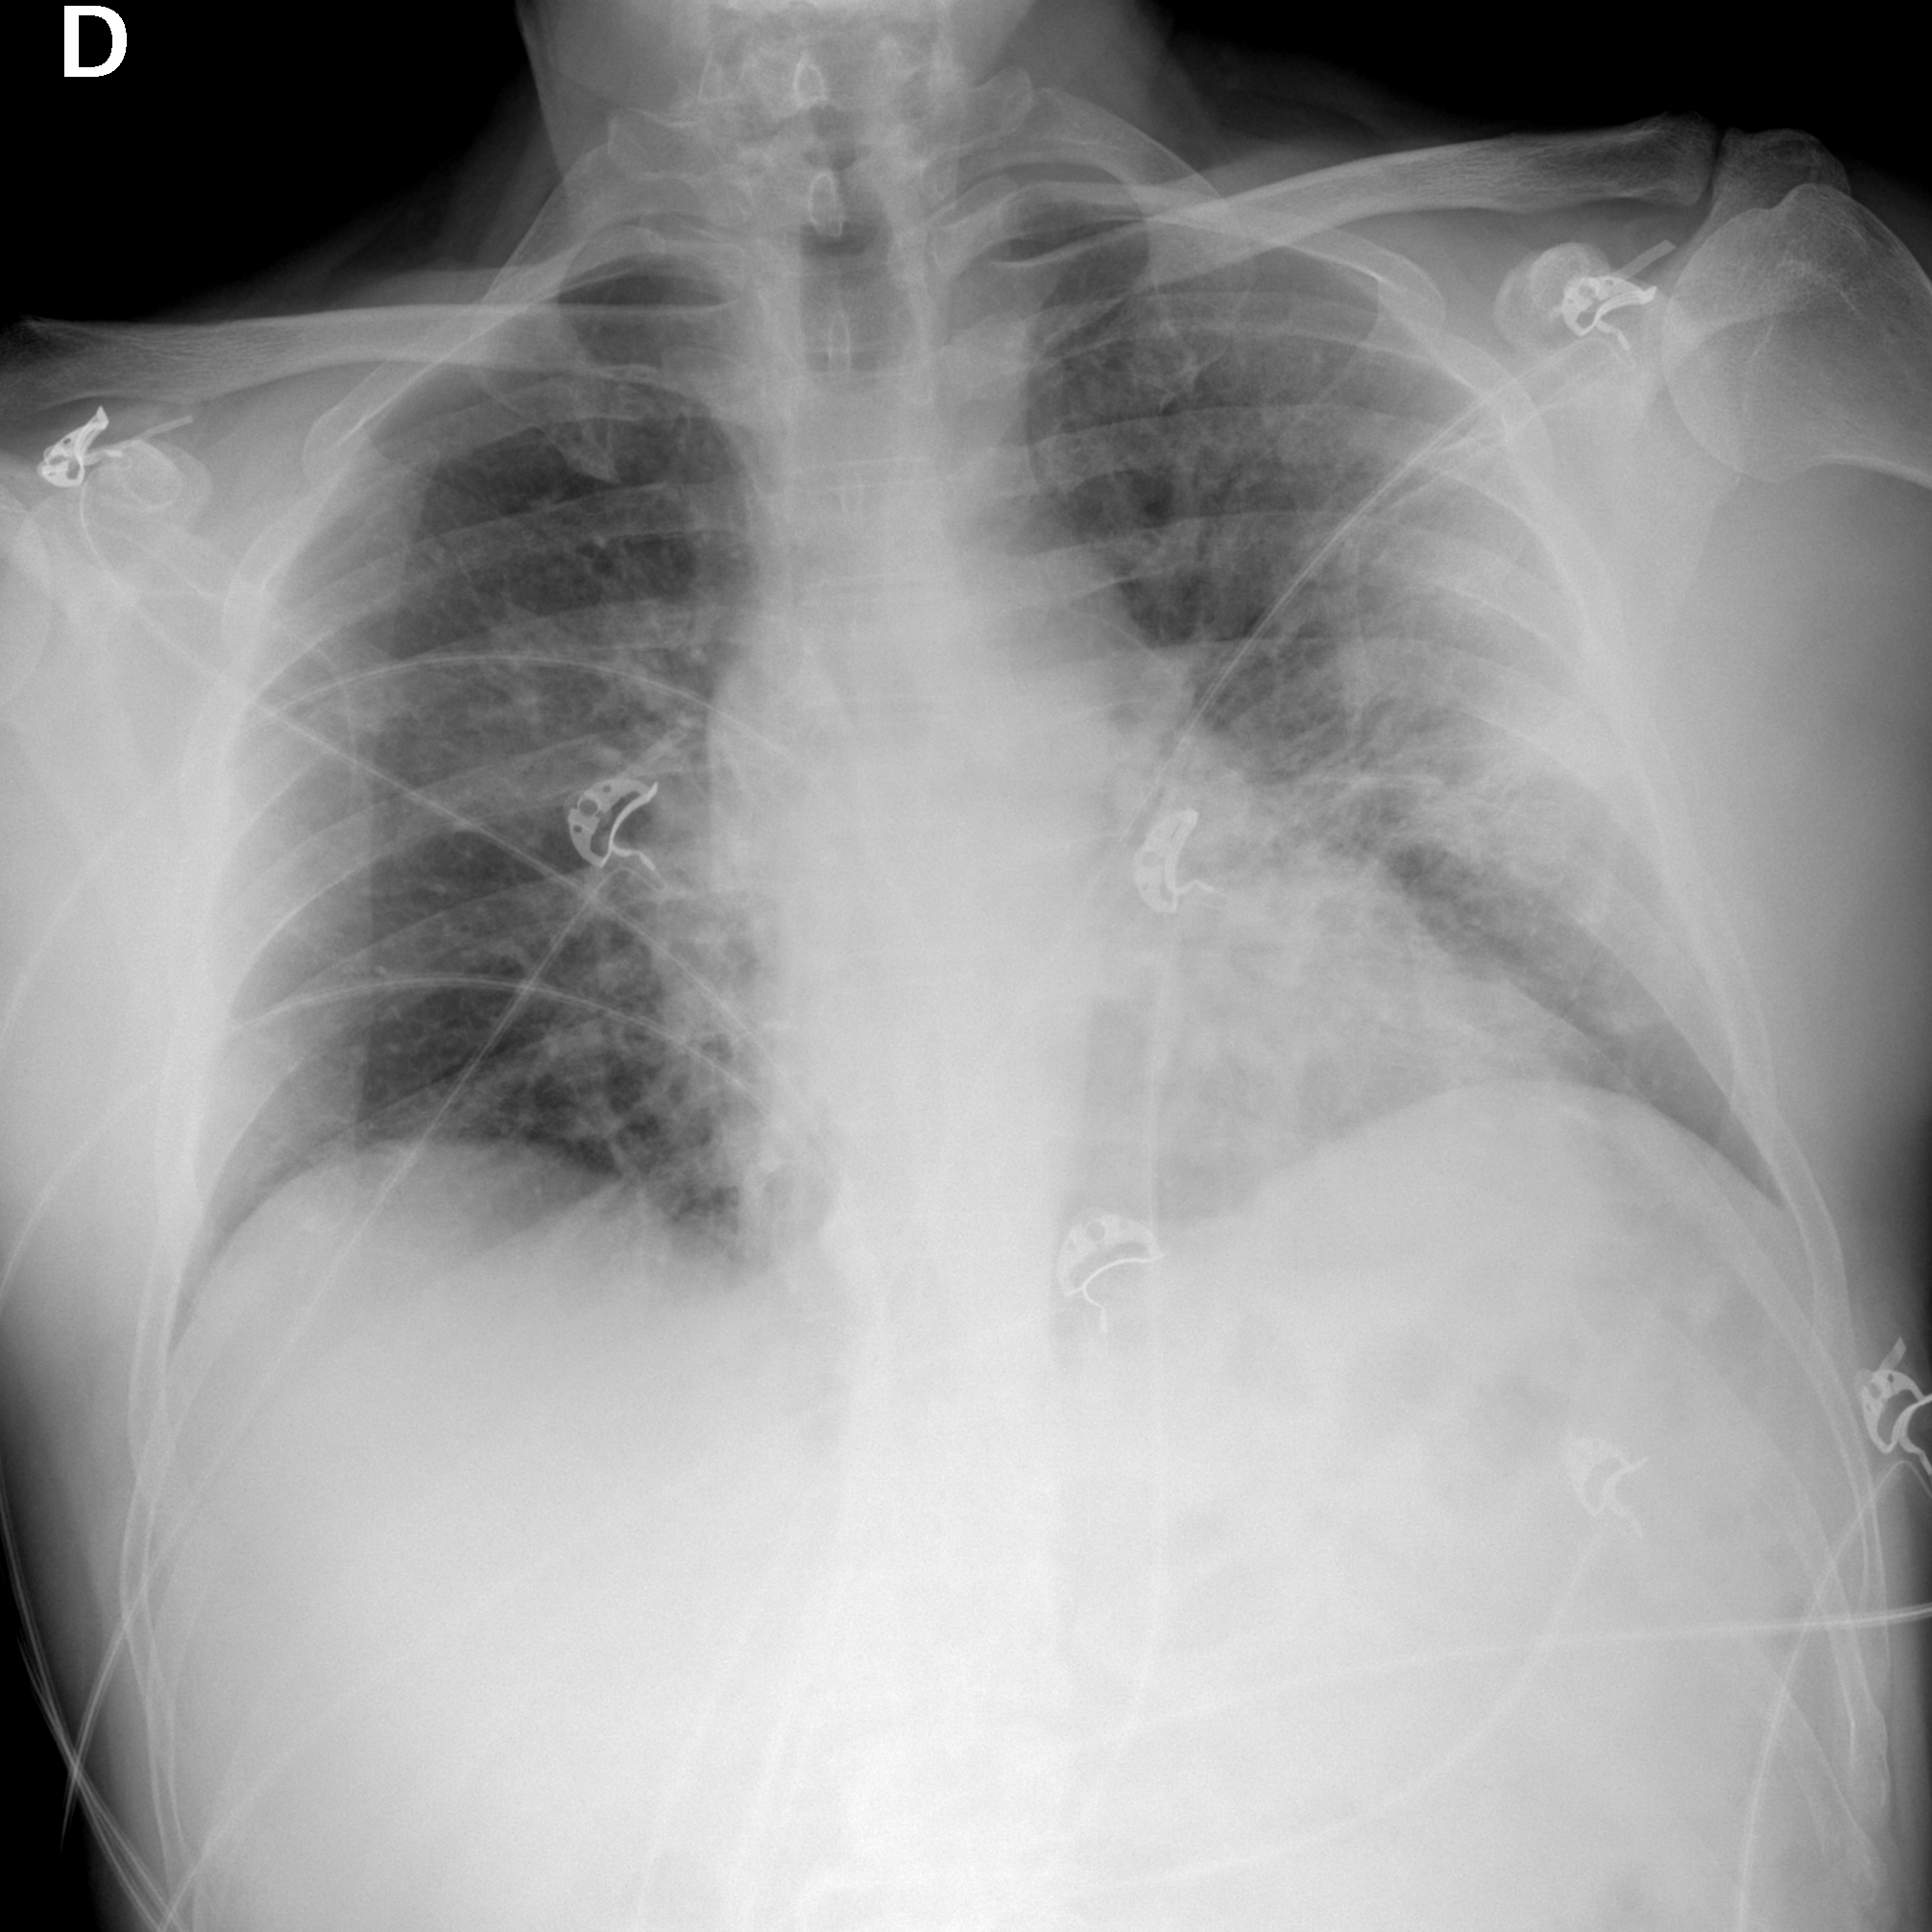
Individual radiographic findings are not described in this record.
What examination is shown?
Examination: chest radiograph, single AP view.
A nasopharyngeal swab confirmed SARS-CoV-2 infection in this patient.